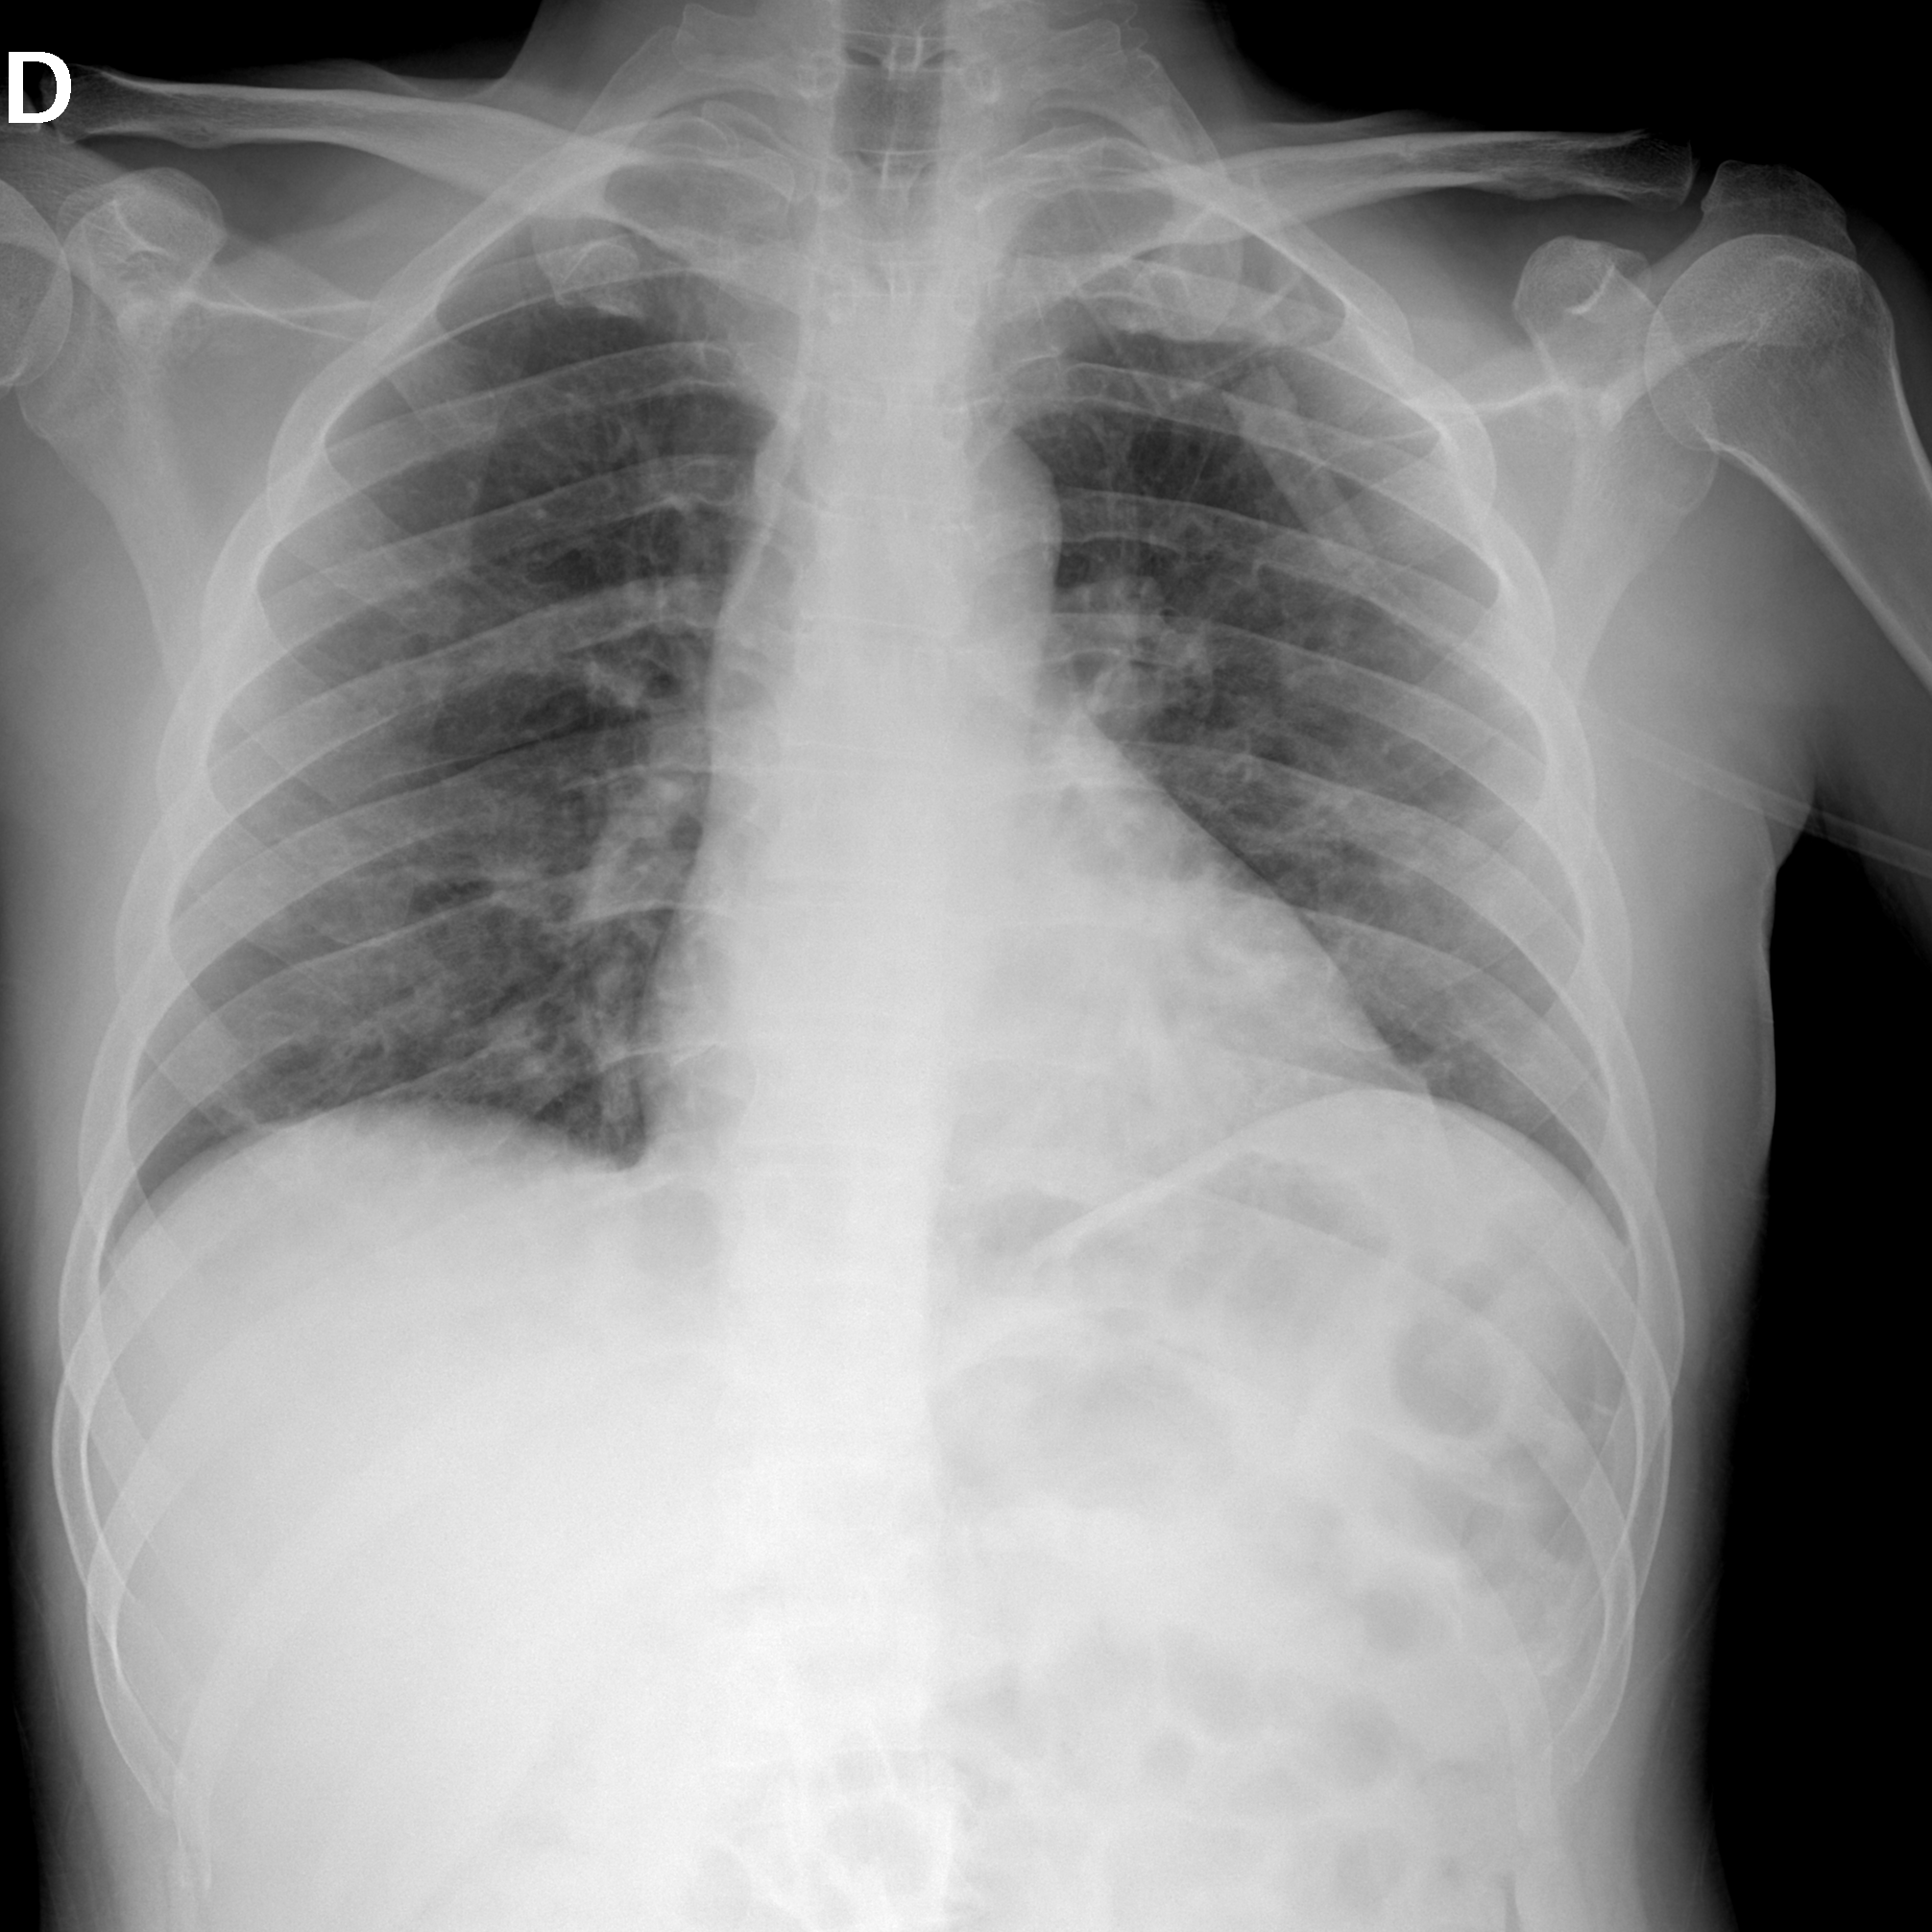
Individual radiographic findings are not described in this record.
Radiograph of the thorax, AP projection.
COVID-19 swab result:
Positive.